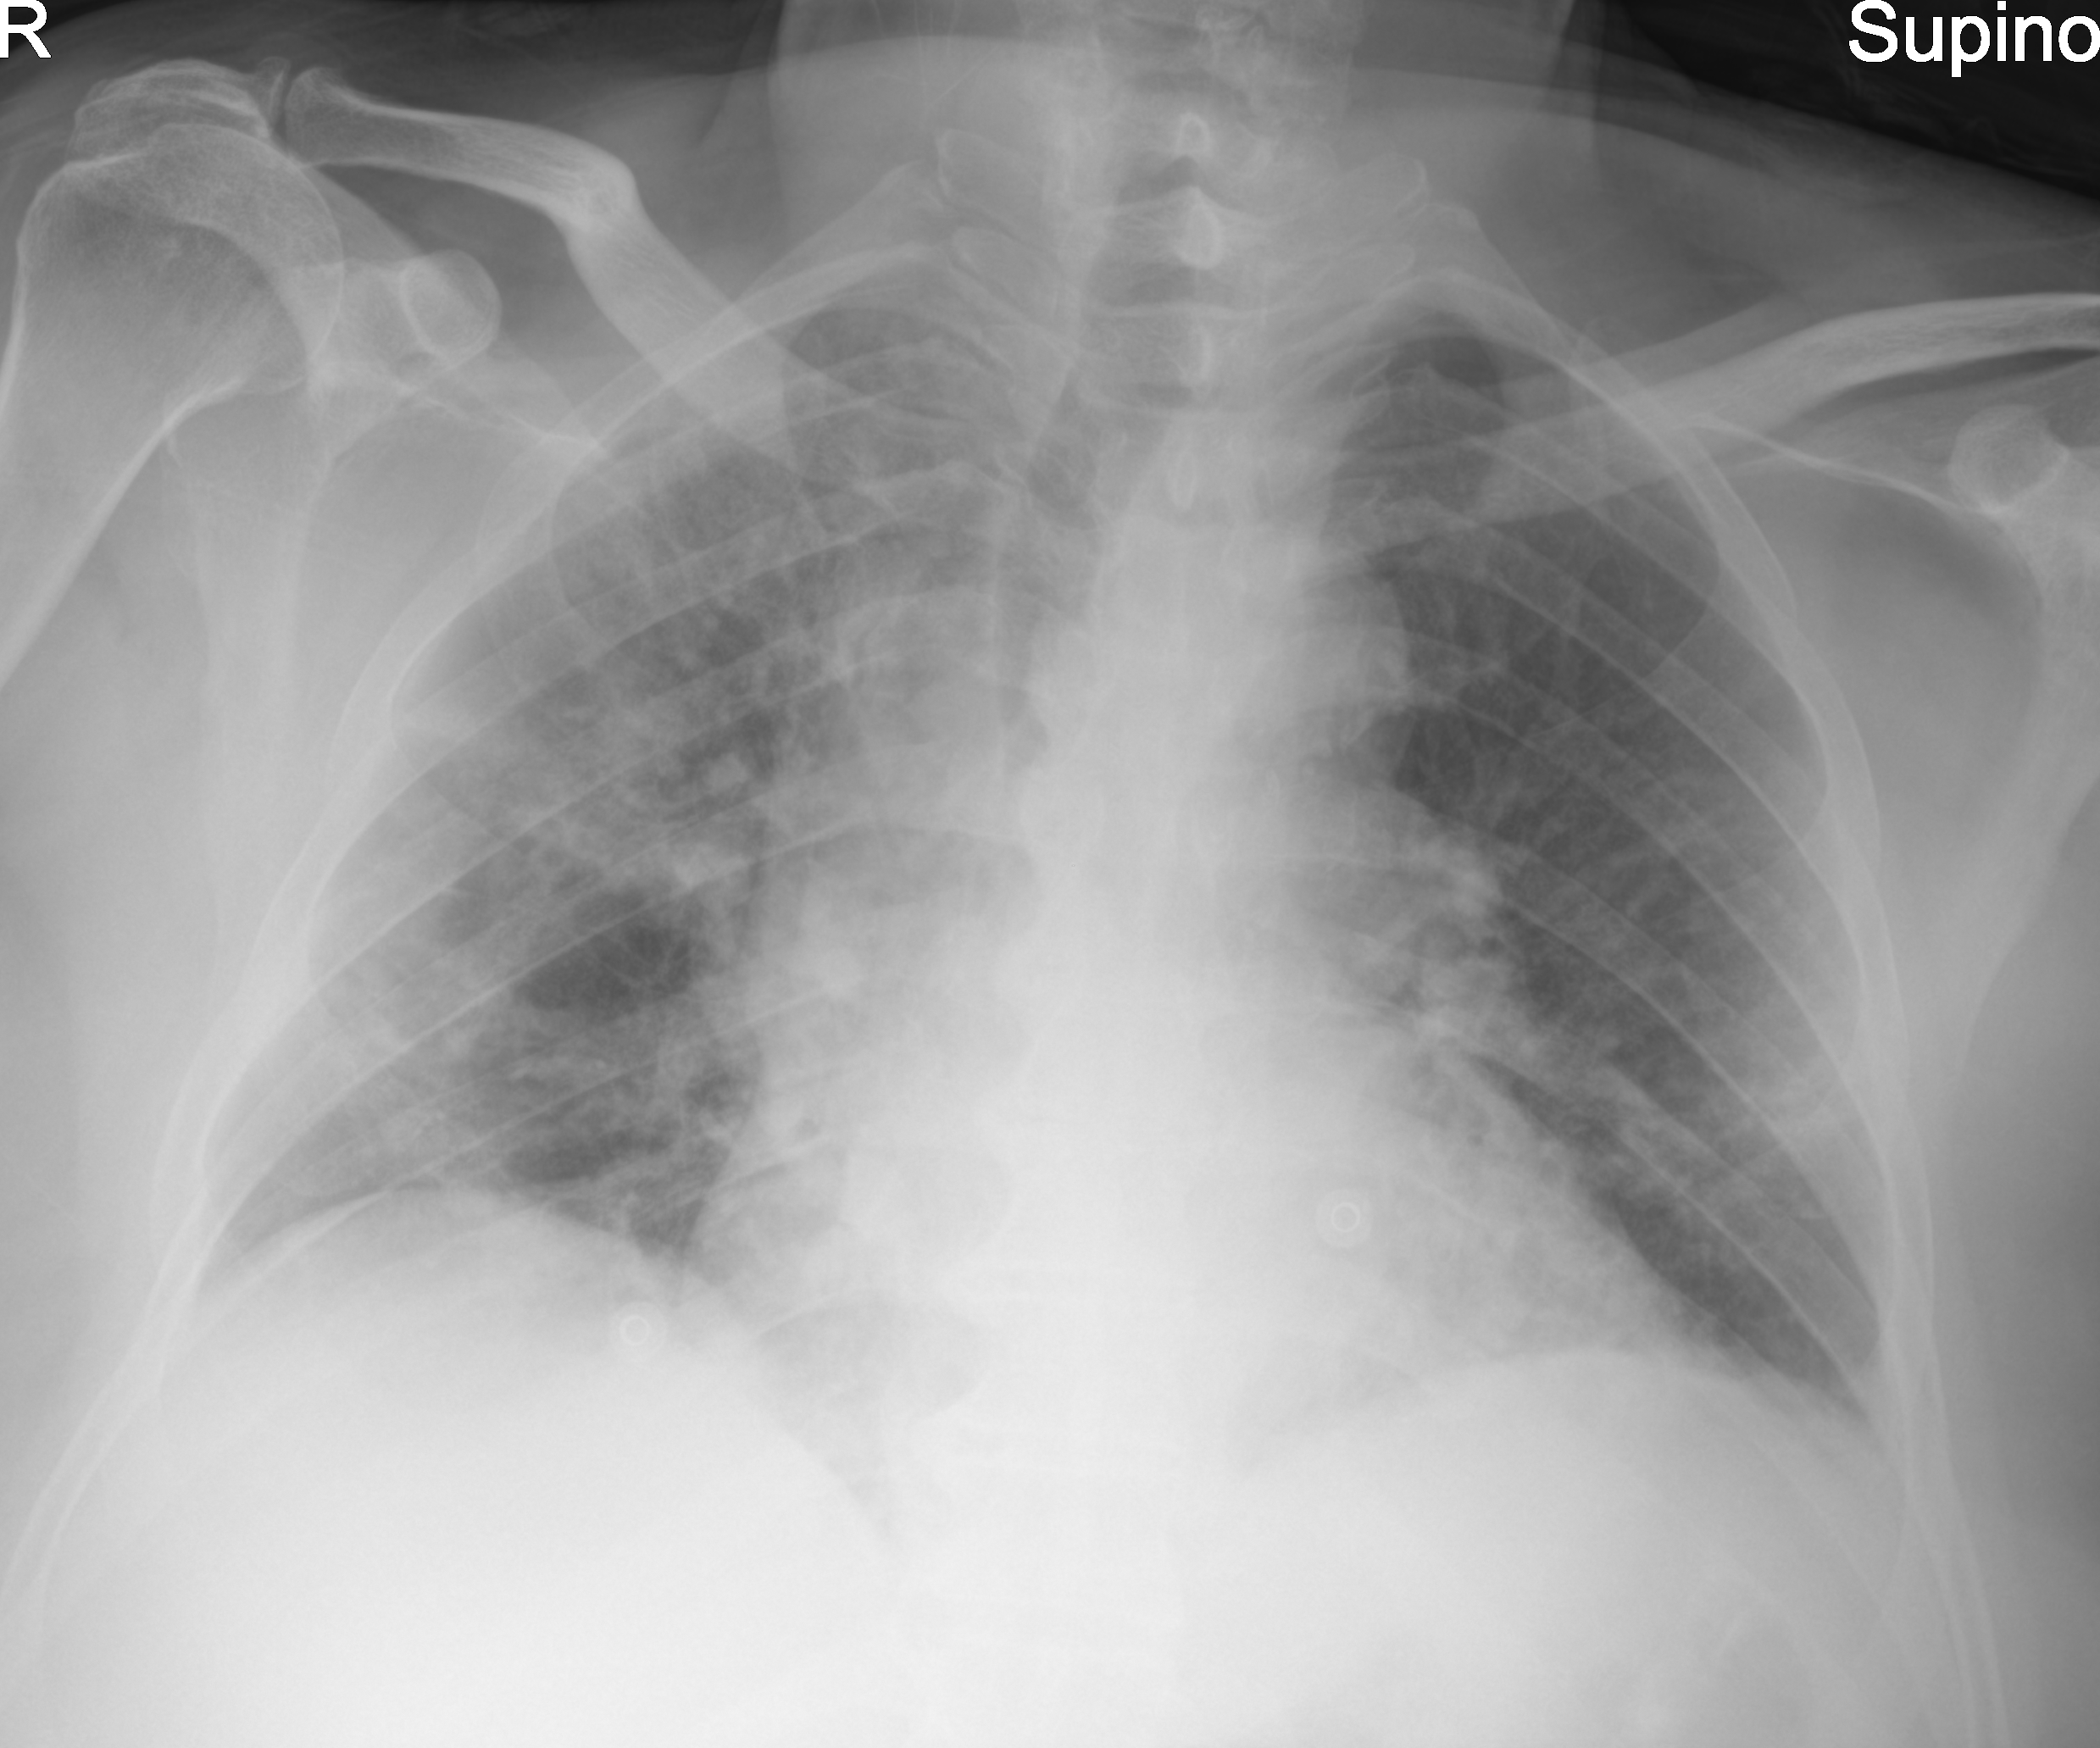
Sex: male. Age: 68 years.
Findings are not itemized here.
This is a chest radiograph in the anteroposterior (AP) projection.
A nasopharyngeal swab confirmed SARS-CoV-2 infection in this patient.